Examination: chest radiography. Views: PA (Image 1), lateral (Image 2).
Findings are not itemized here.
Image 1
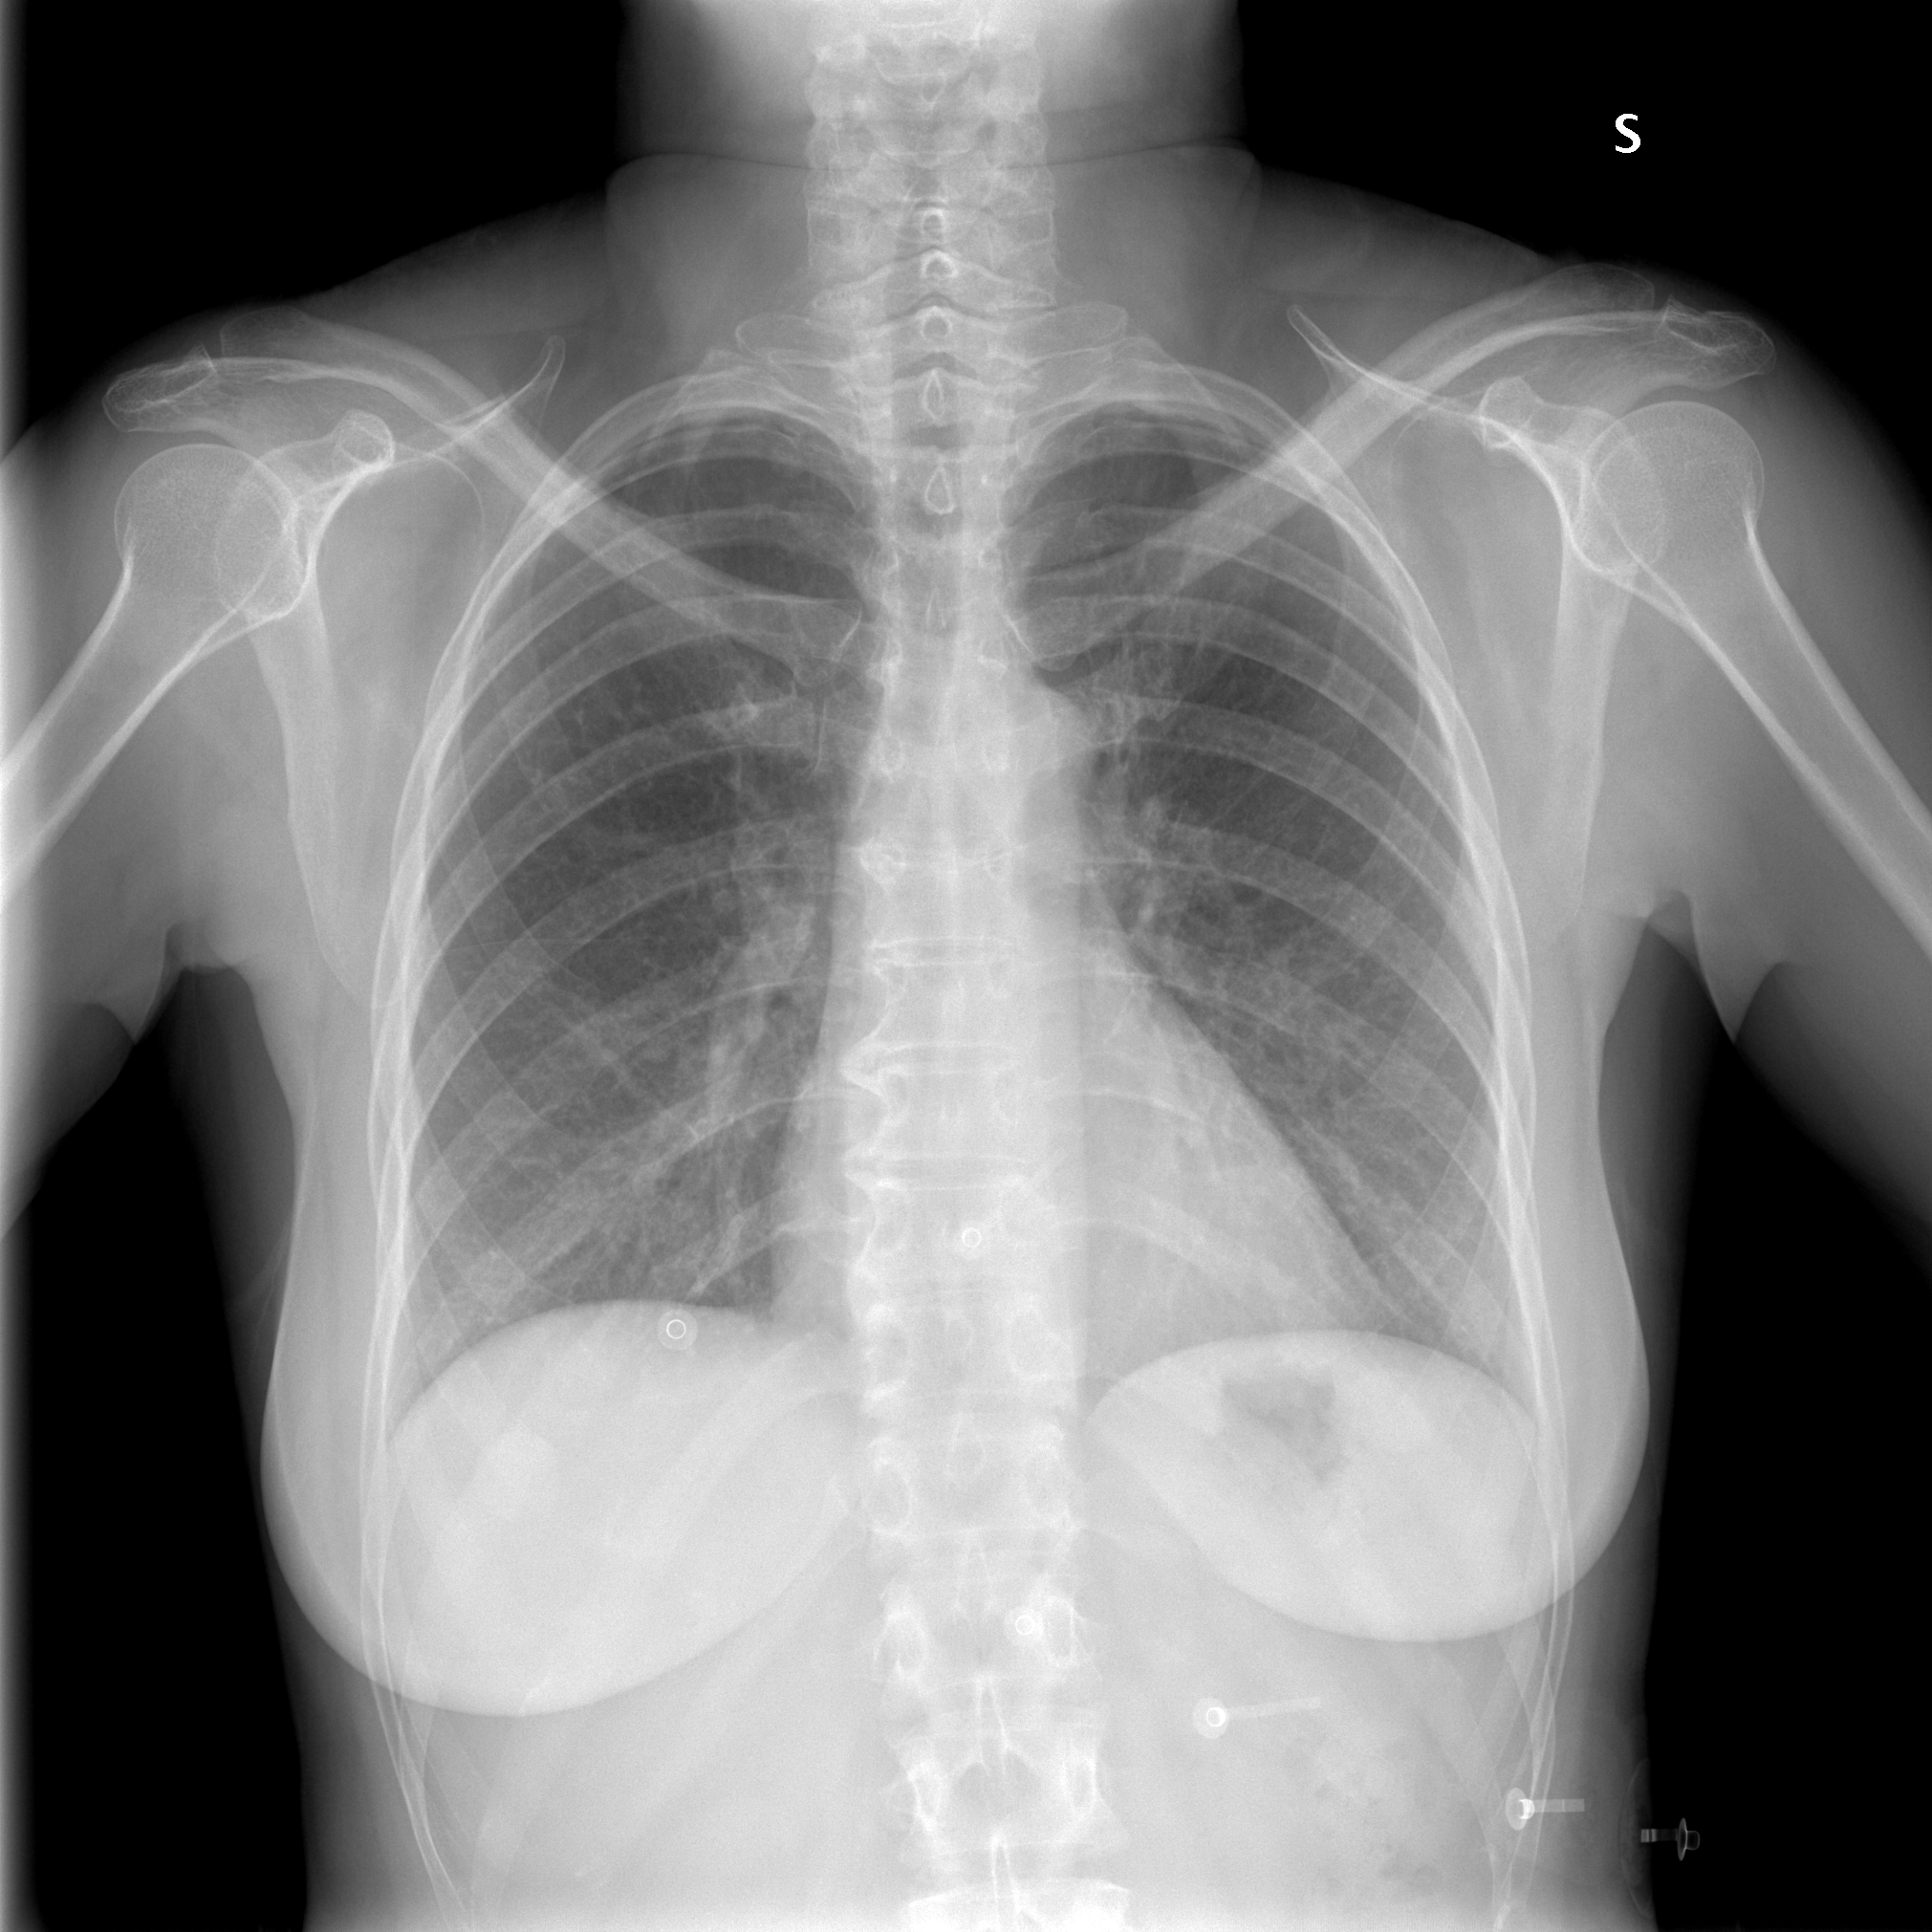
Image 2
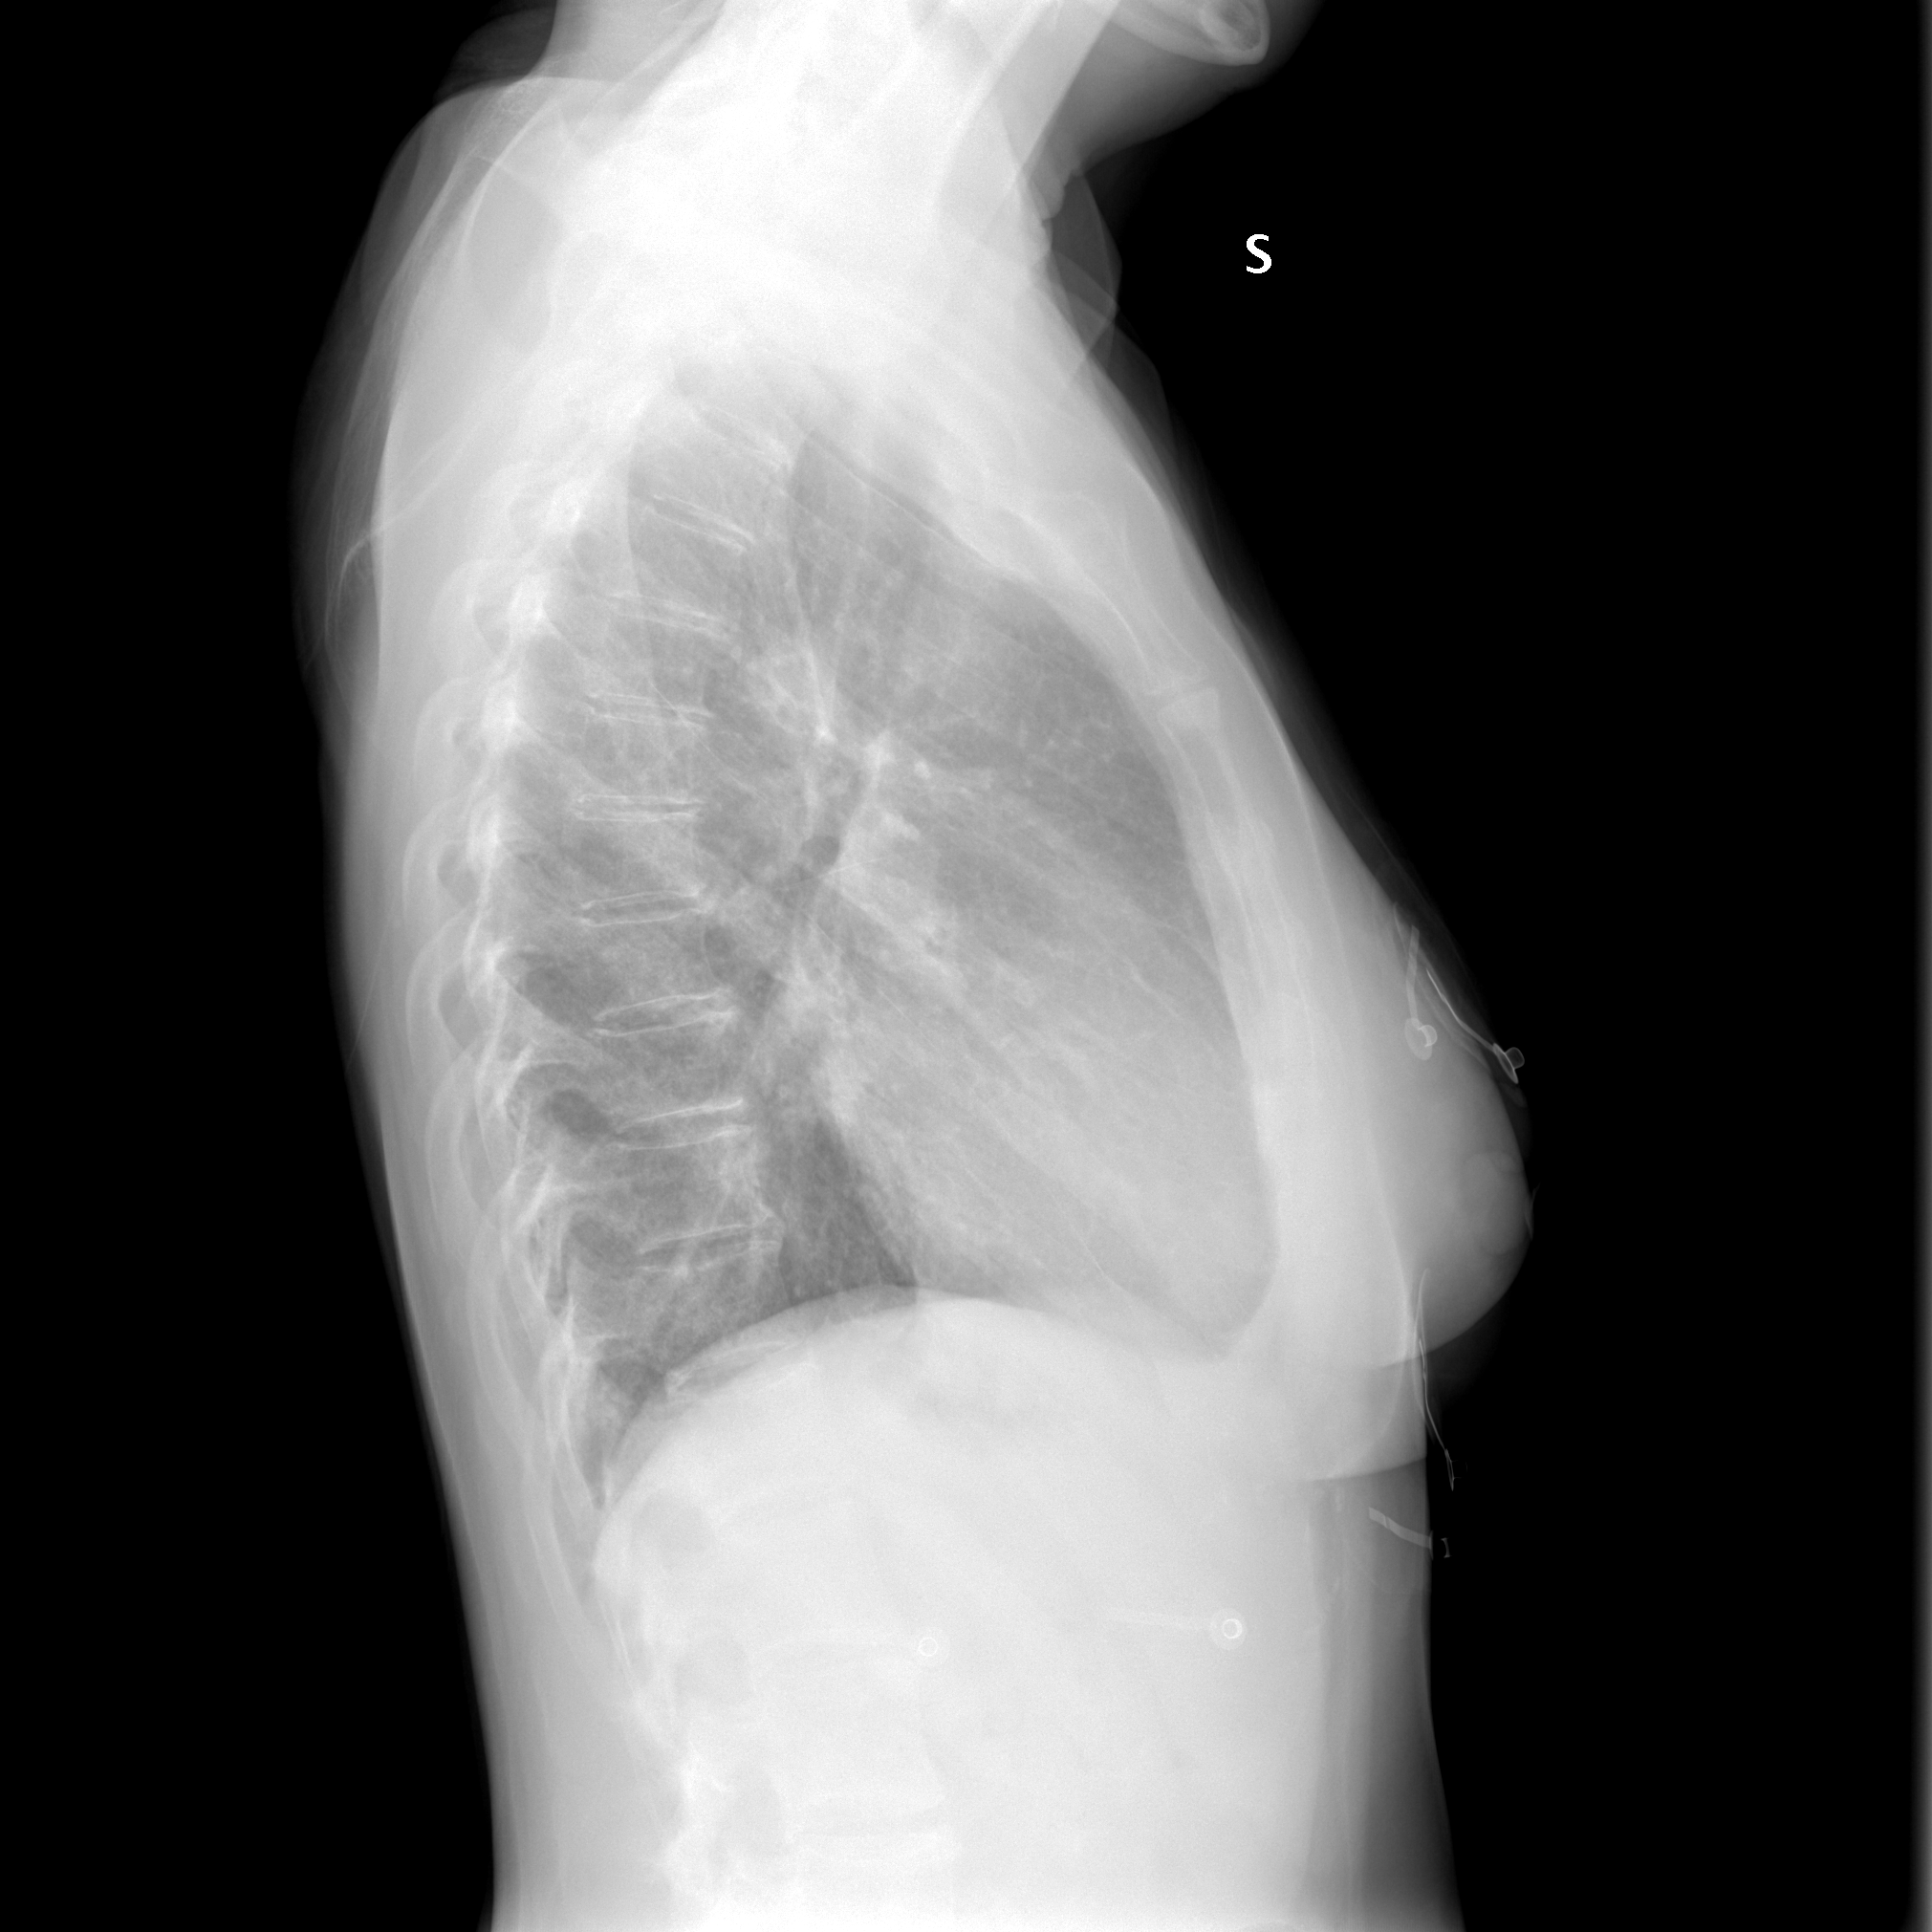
{"sars_cov_2_swab": "negative", "finding_label": "no apparent lung abnormality"}